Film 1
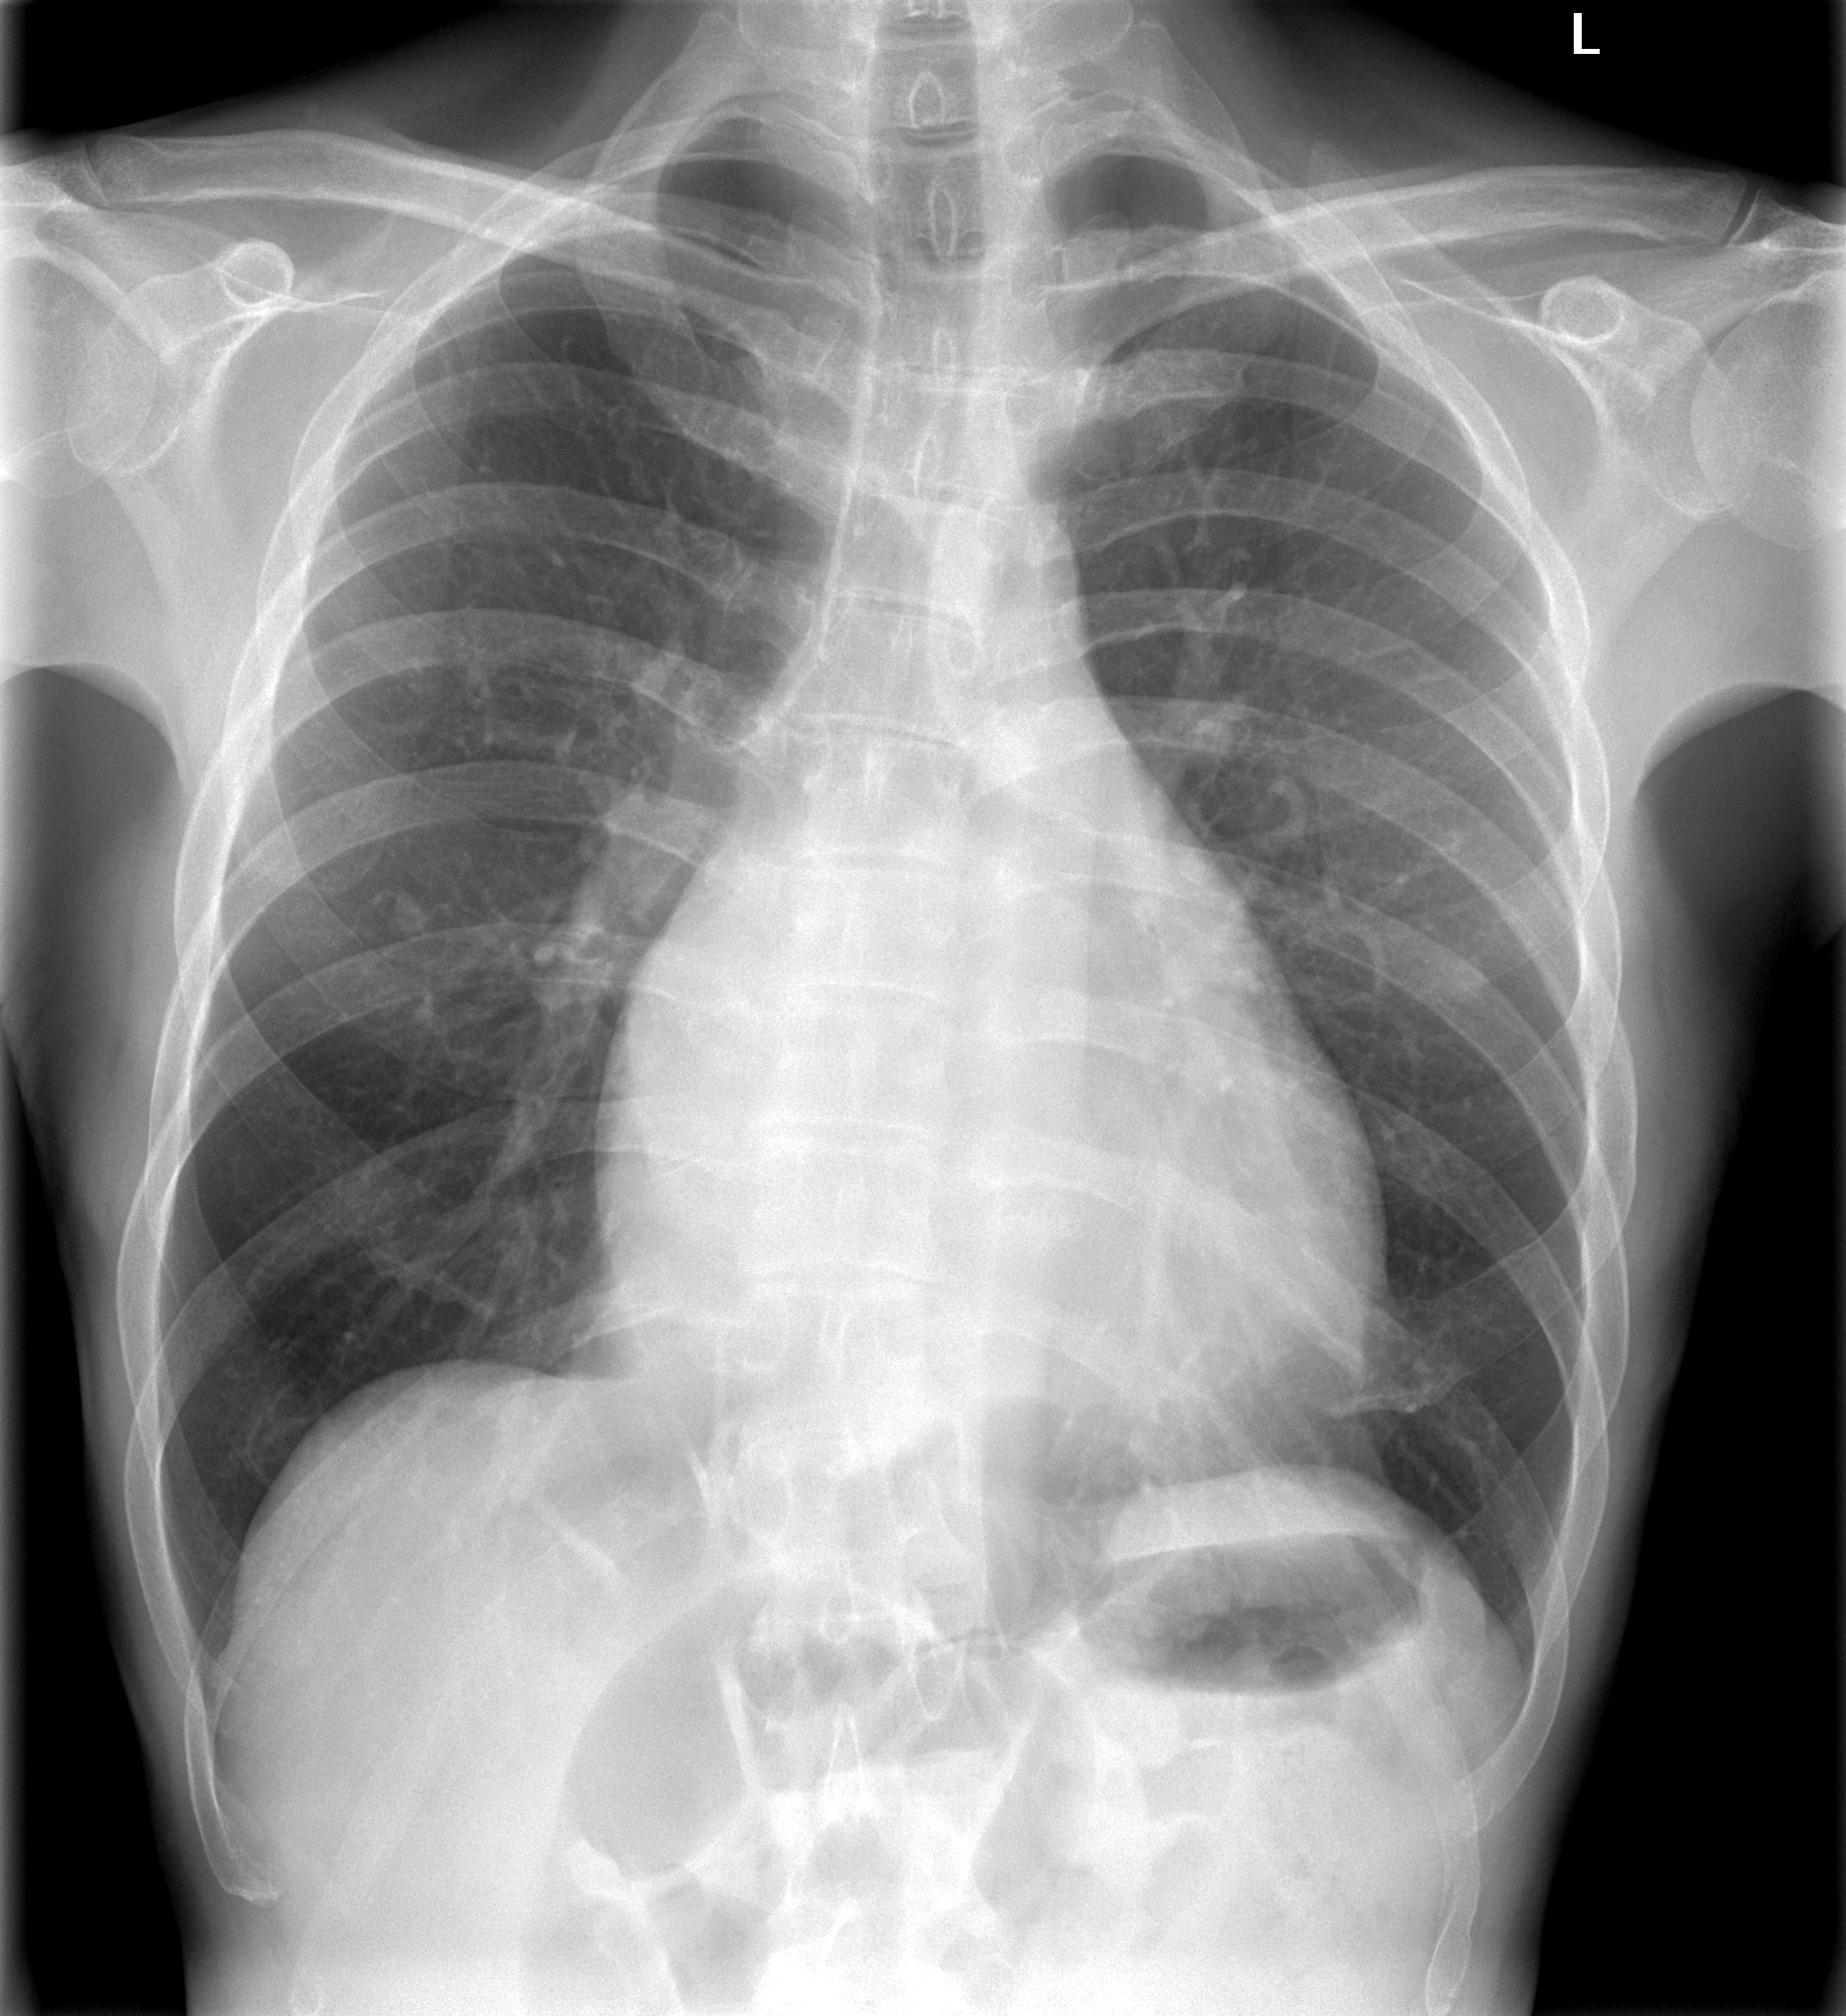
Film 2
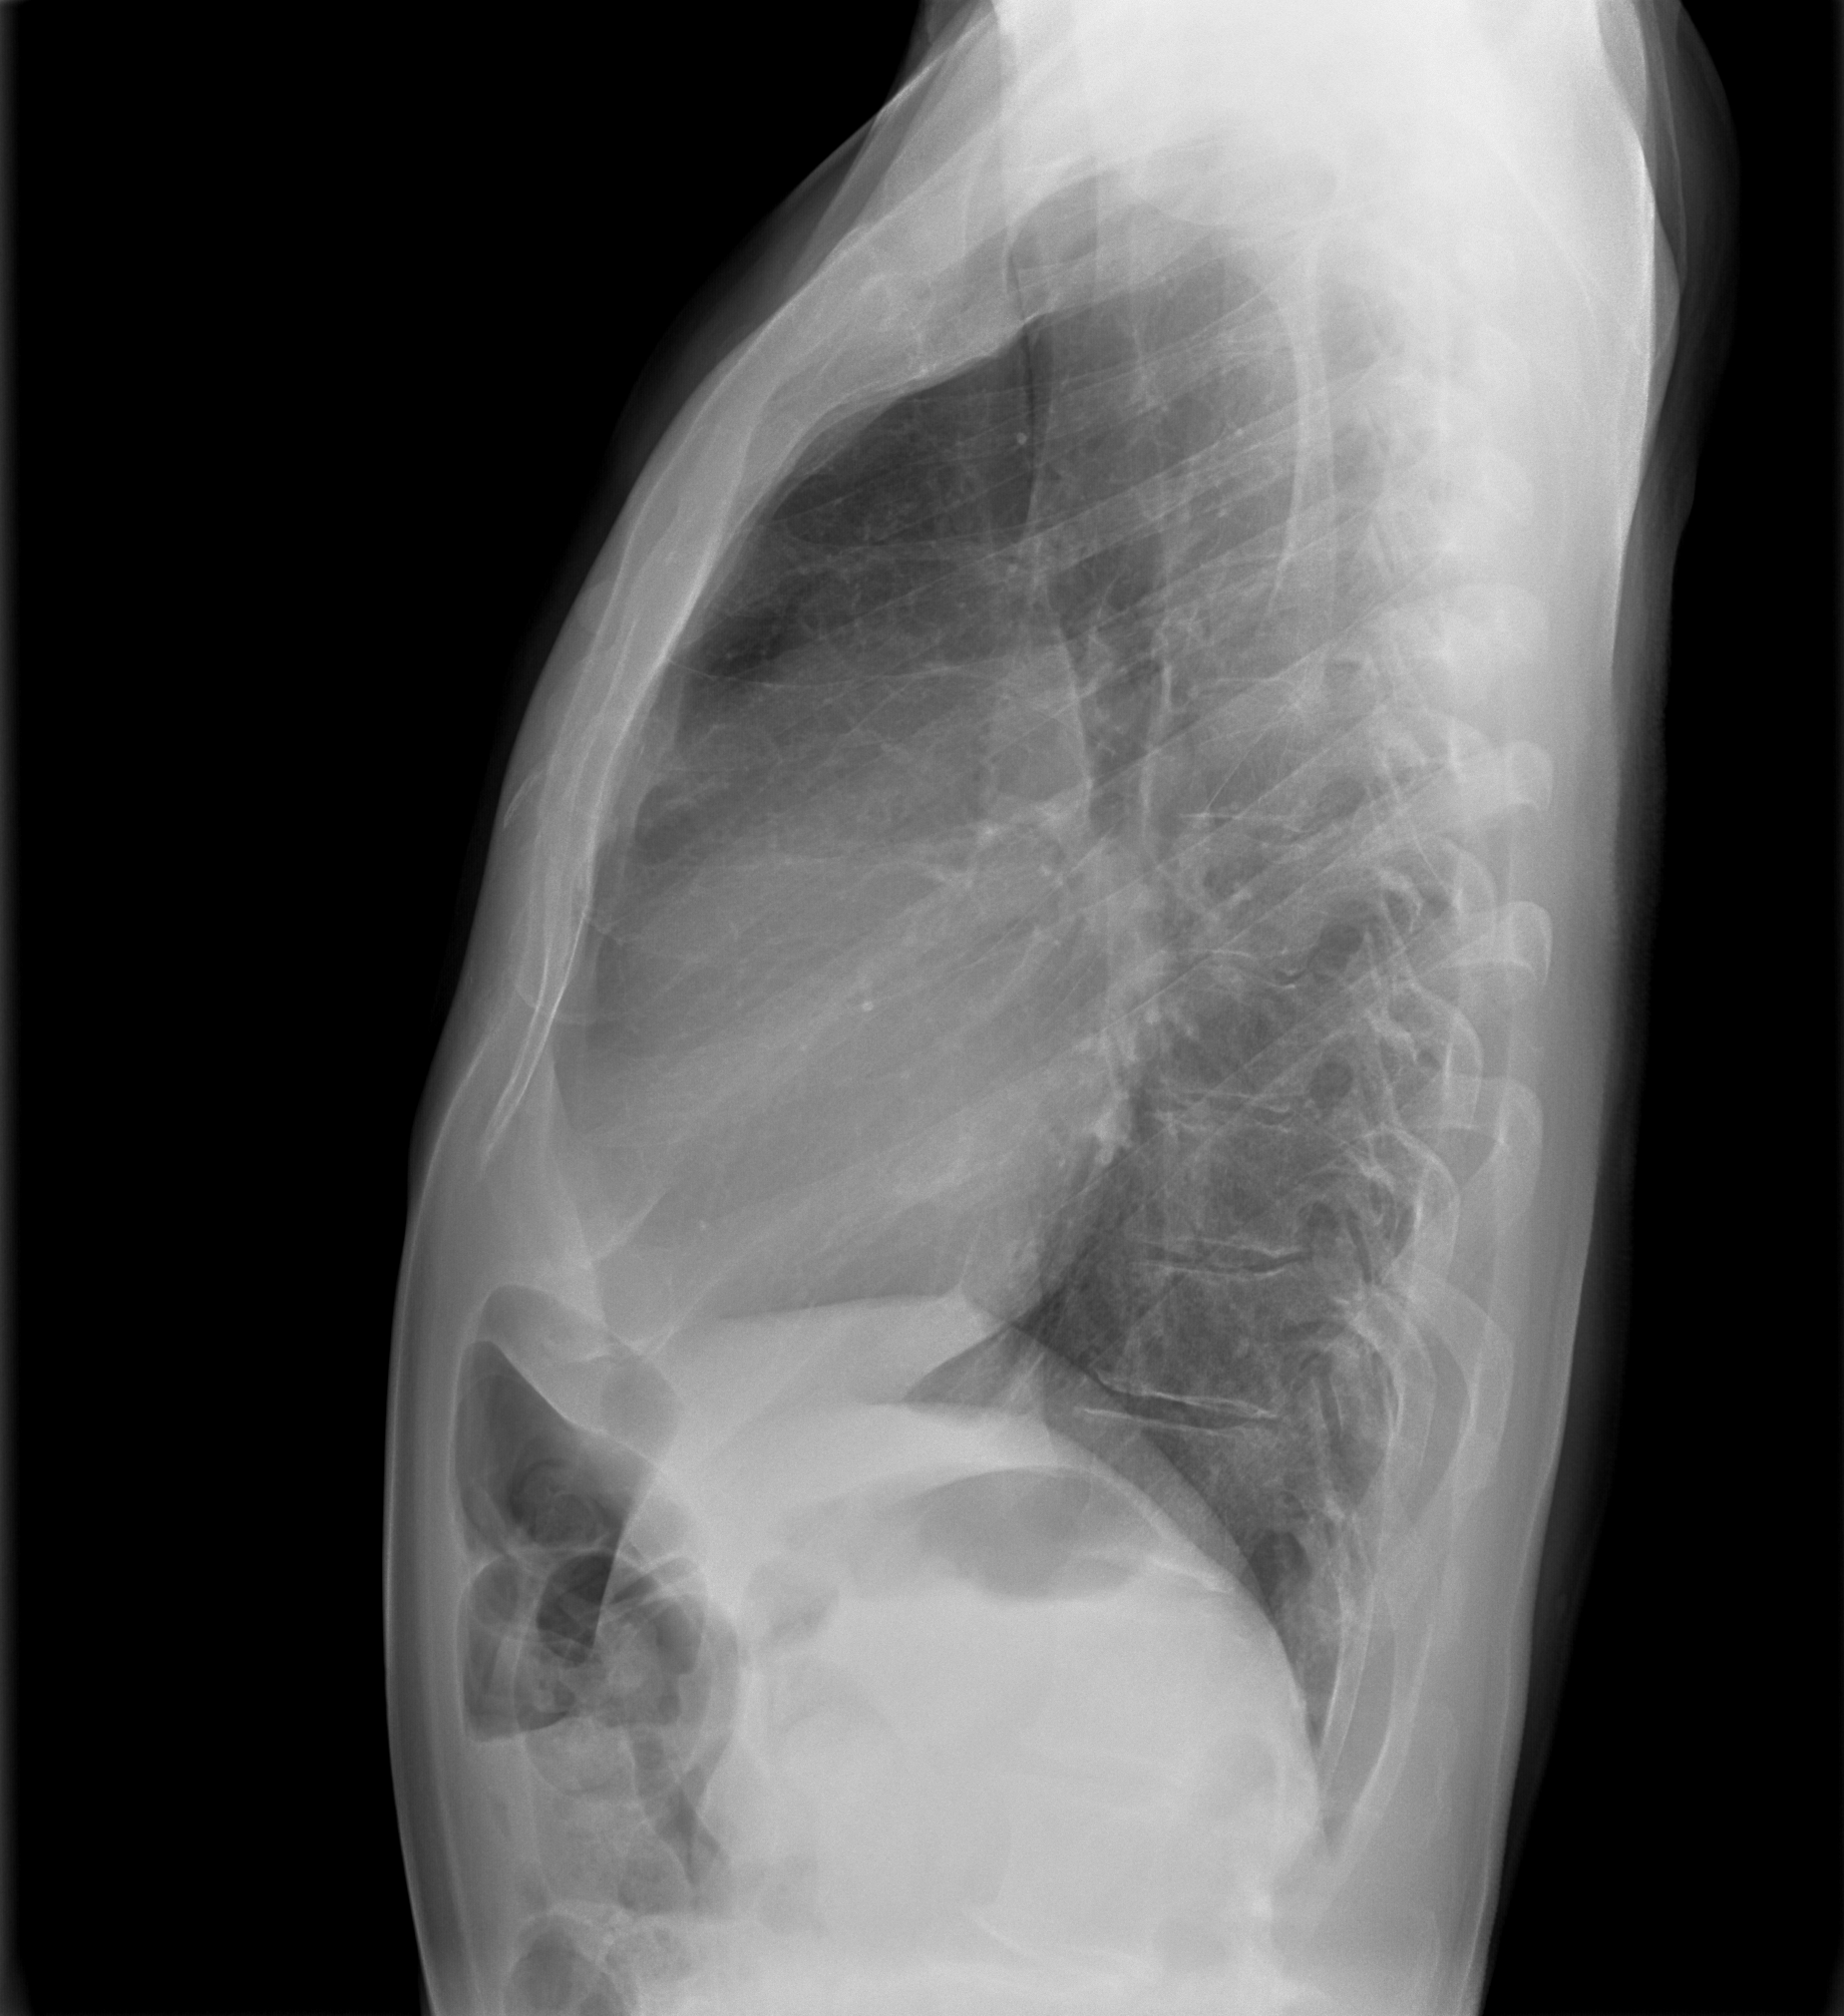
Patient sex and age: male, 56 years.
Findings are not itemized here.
Chest X-ray, two images: PA (Film 1), lateral (Film 2).
The nasopharyngeal swab was positive for SARS-CoV-2.
No apparent lung pathology was recorded.